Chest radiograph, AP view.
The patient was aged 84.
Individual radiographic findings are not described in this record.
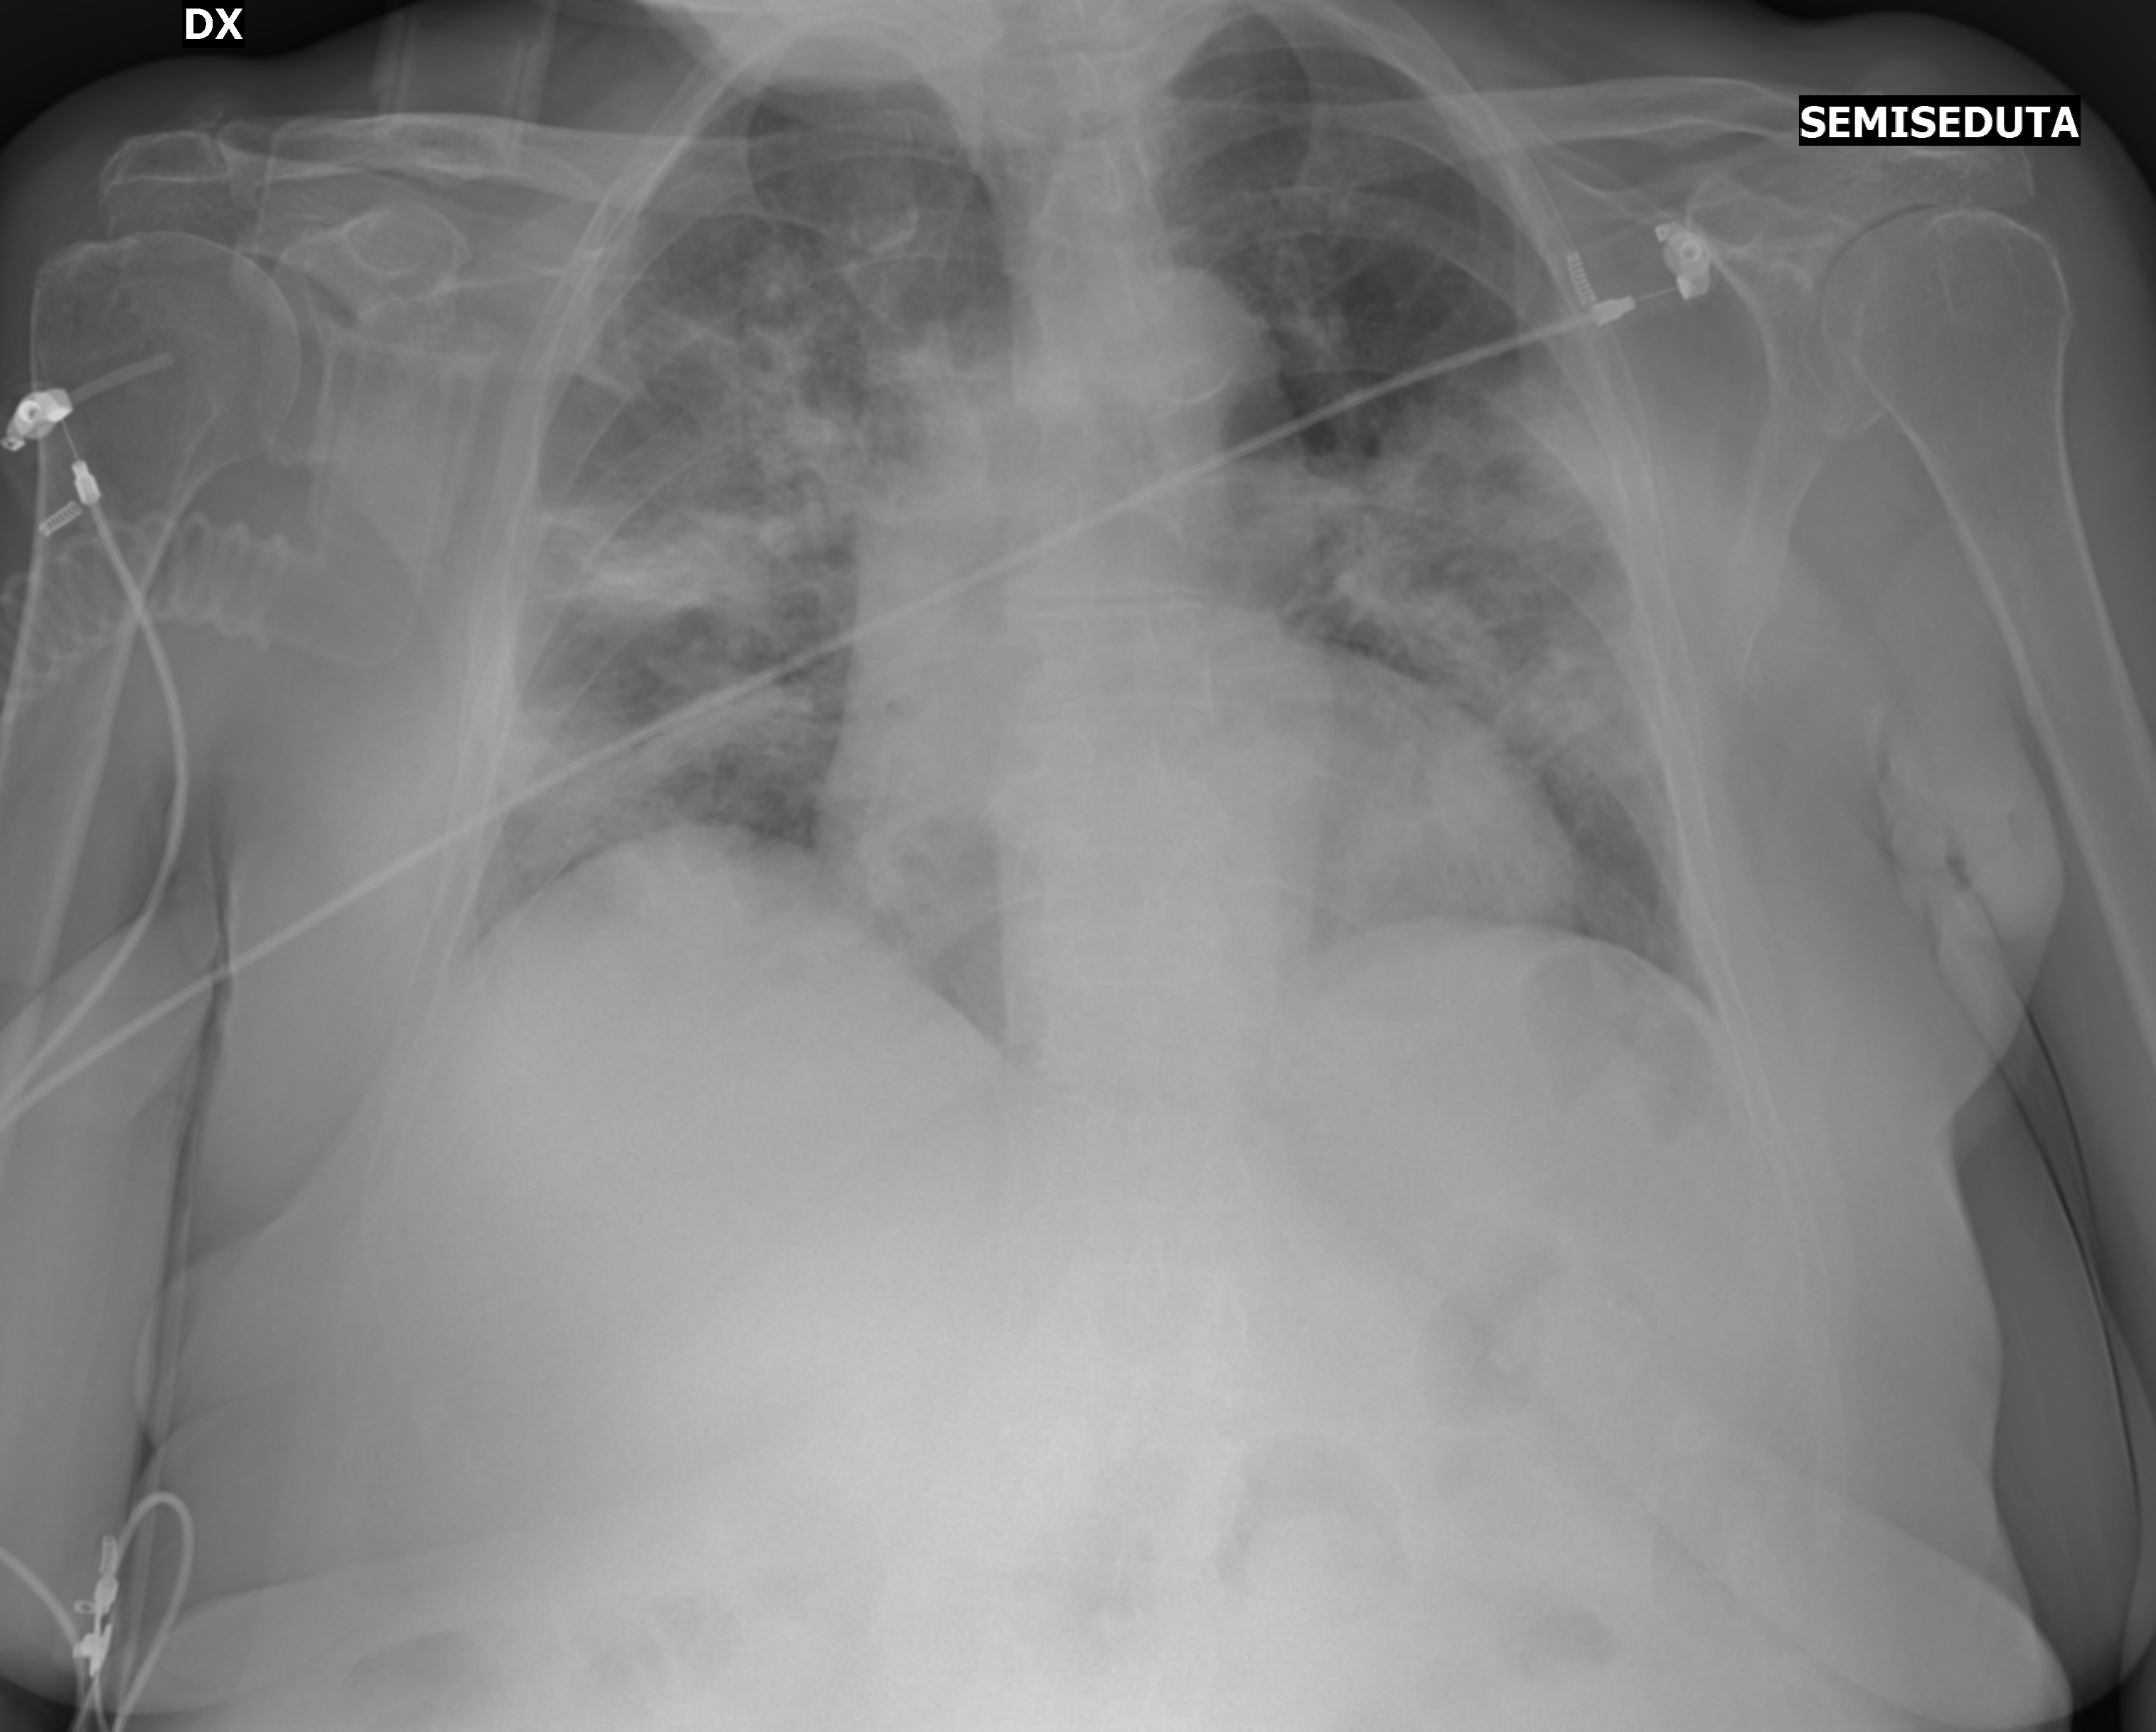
Patient sex: female
SARS-CoV-2 swab result: positive (virus detected)